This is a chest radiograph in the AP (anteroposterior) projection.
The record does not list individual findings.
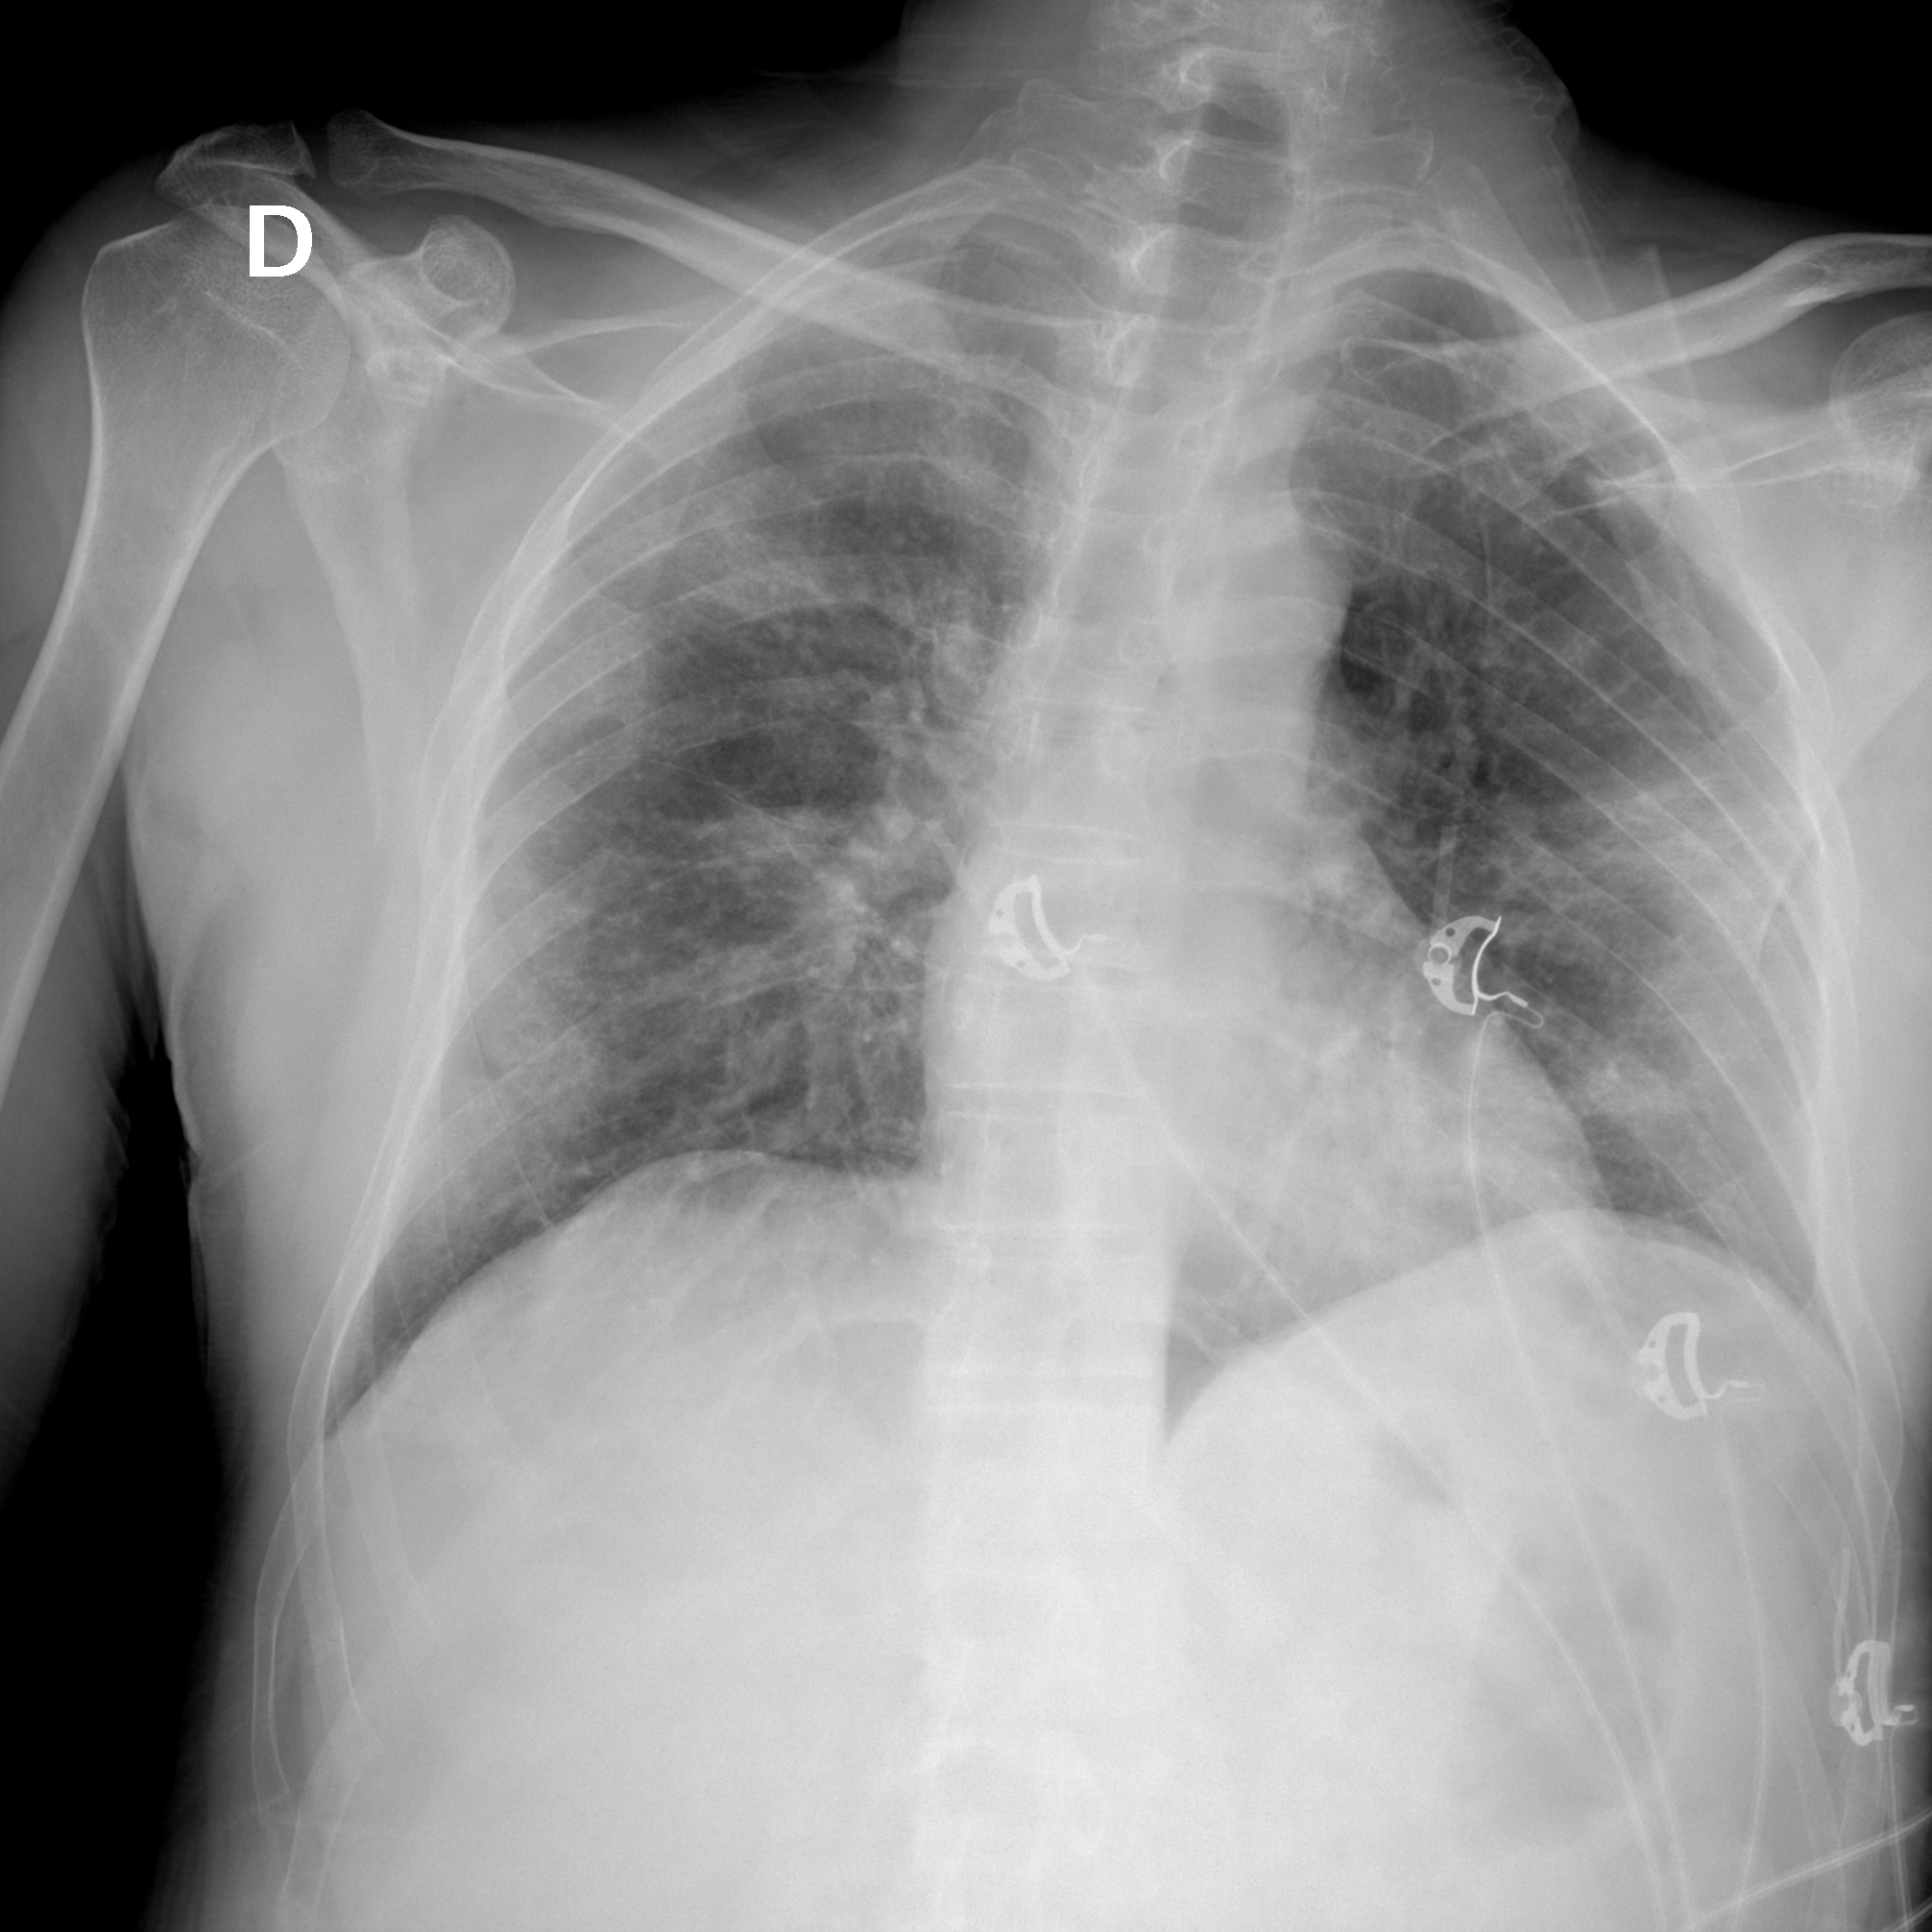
LABORATORY (SARS-CoV-2, nasopharyngeal swab):
Positive (virus detected).